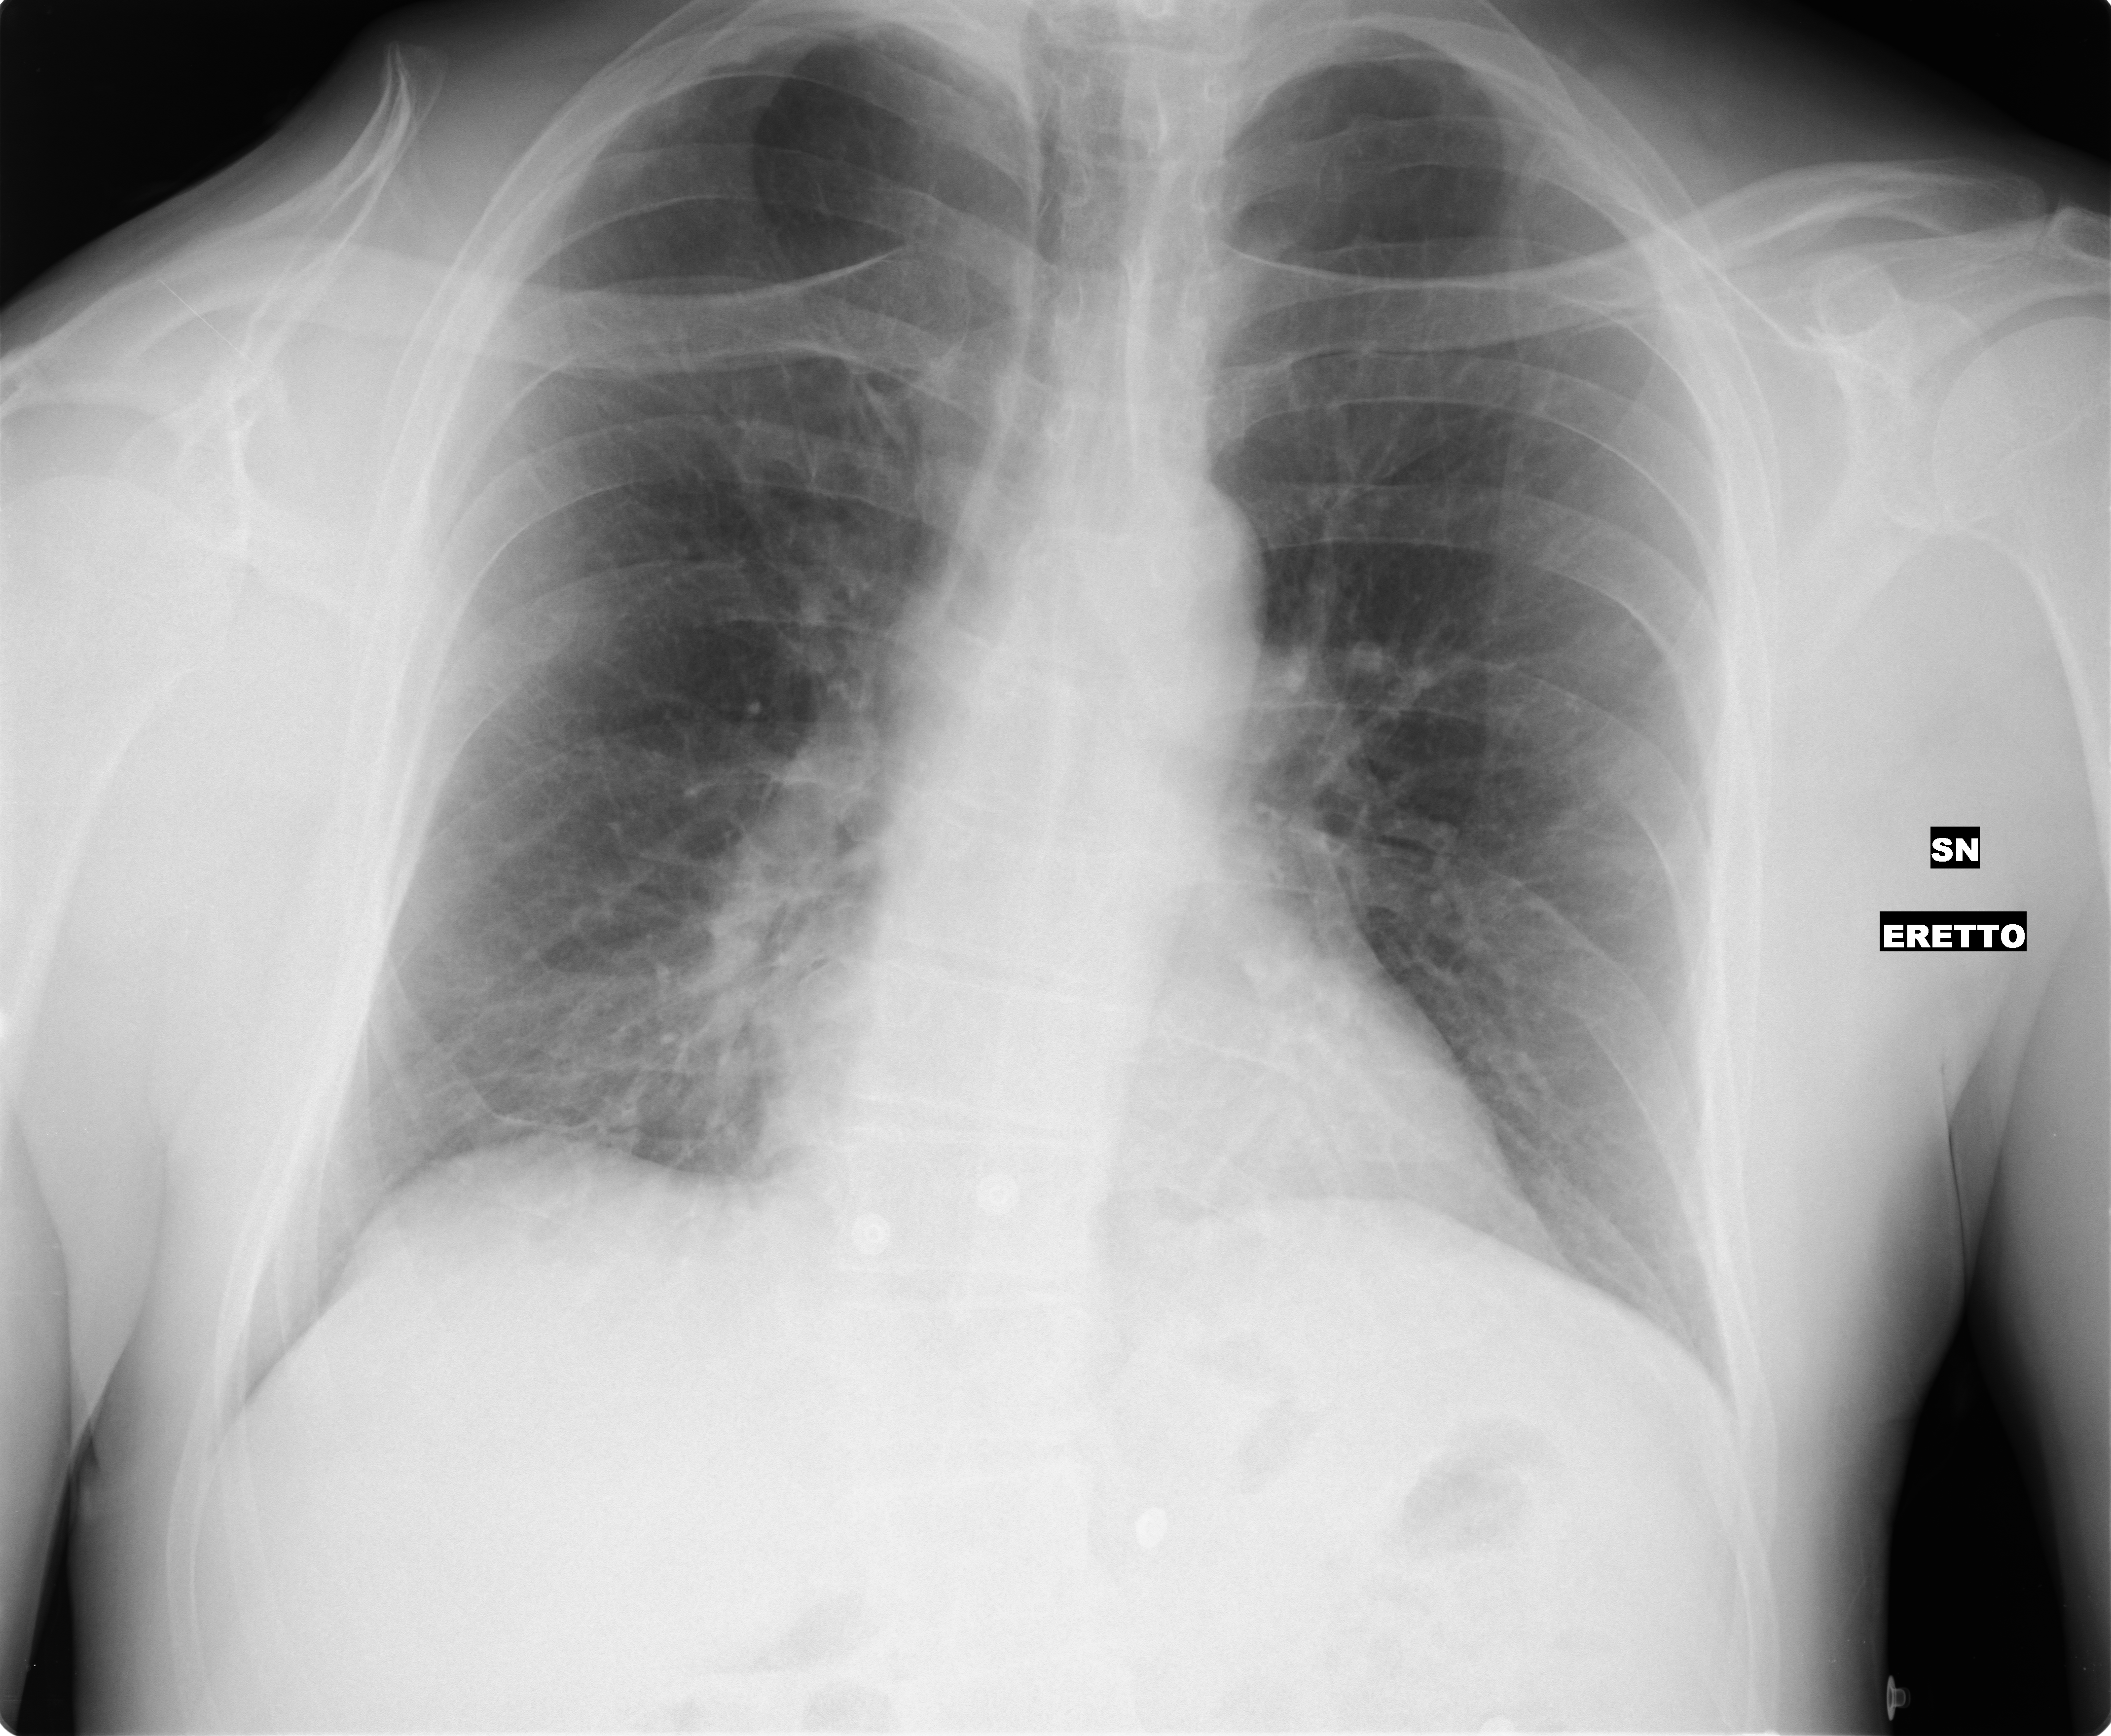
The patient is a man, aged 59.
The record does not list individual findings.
Chest X-ray (CXR).
The patient tested positive for COVID-19 on a nasopharyngeal swab.
On radiologist review, at least one radiological finding was present.